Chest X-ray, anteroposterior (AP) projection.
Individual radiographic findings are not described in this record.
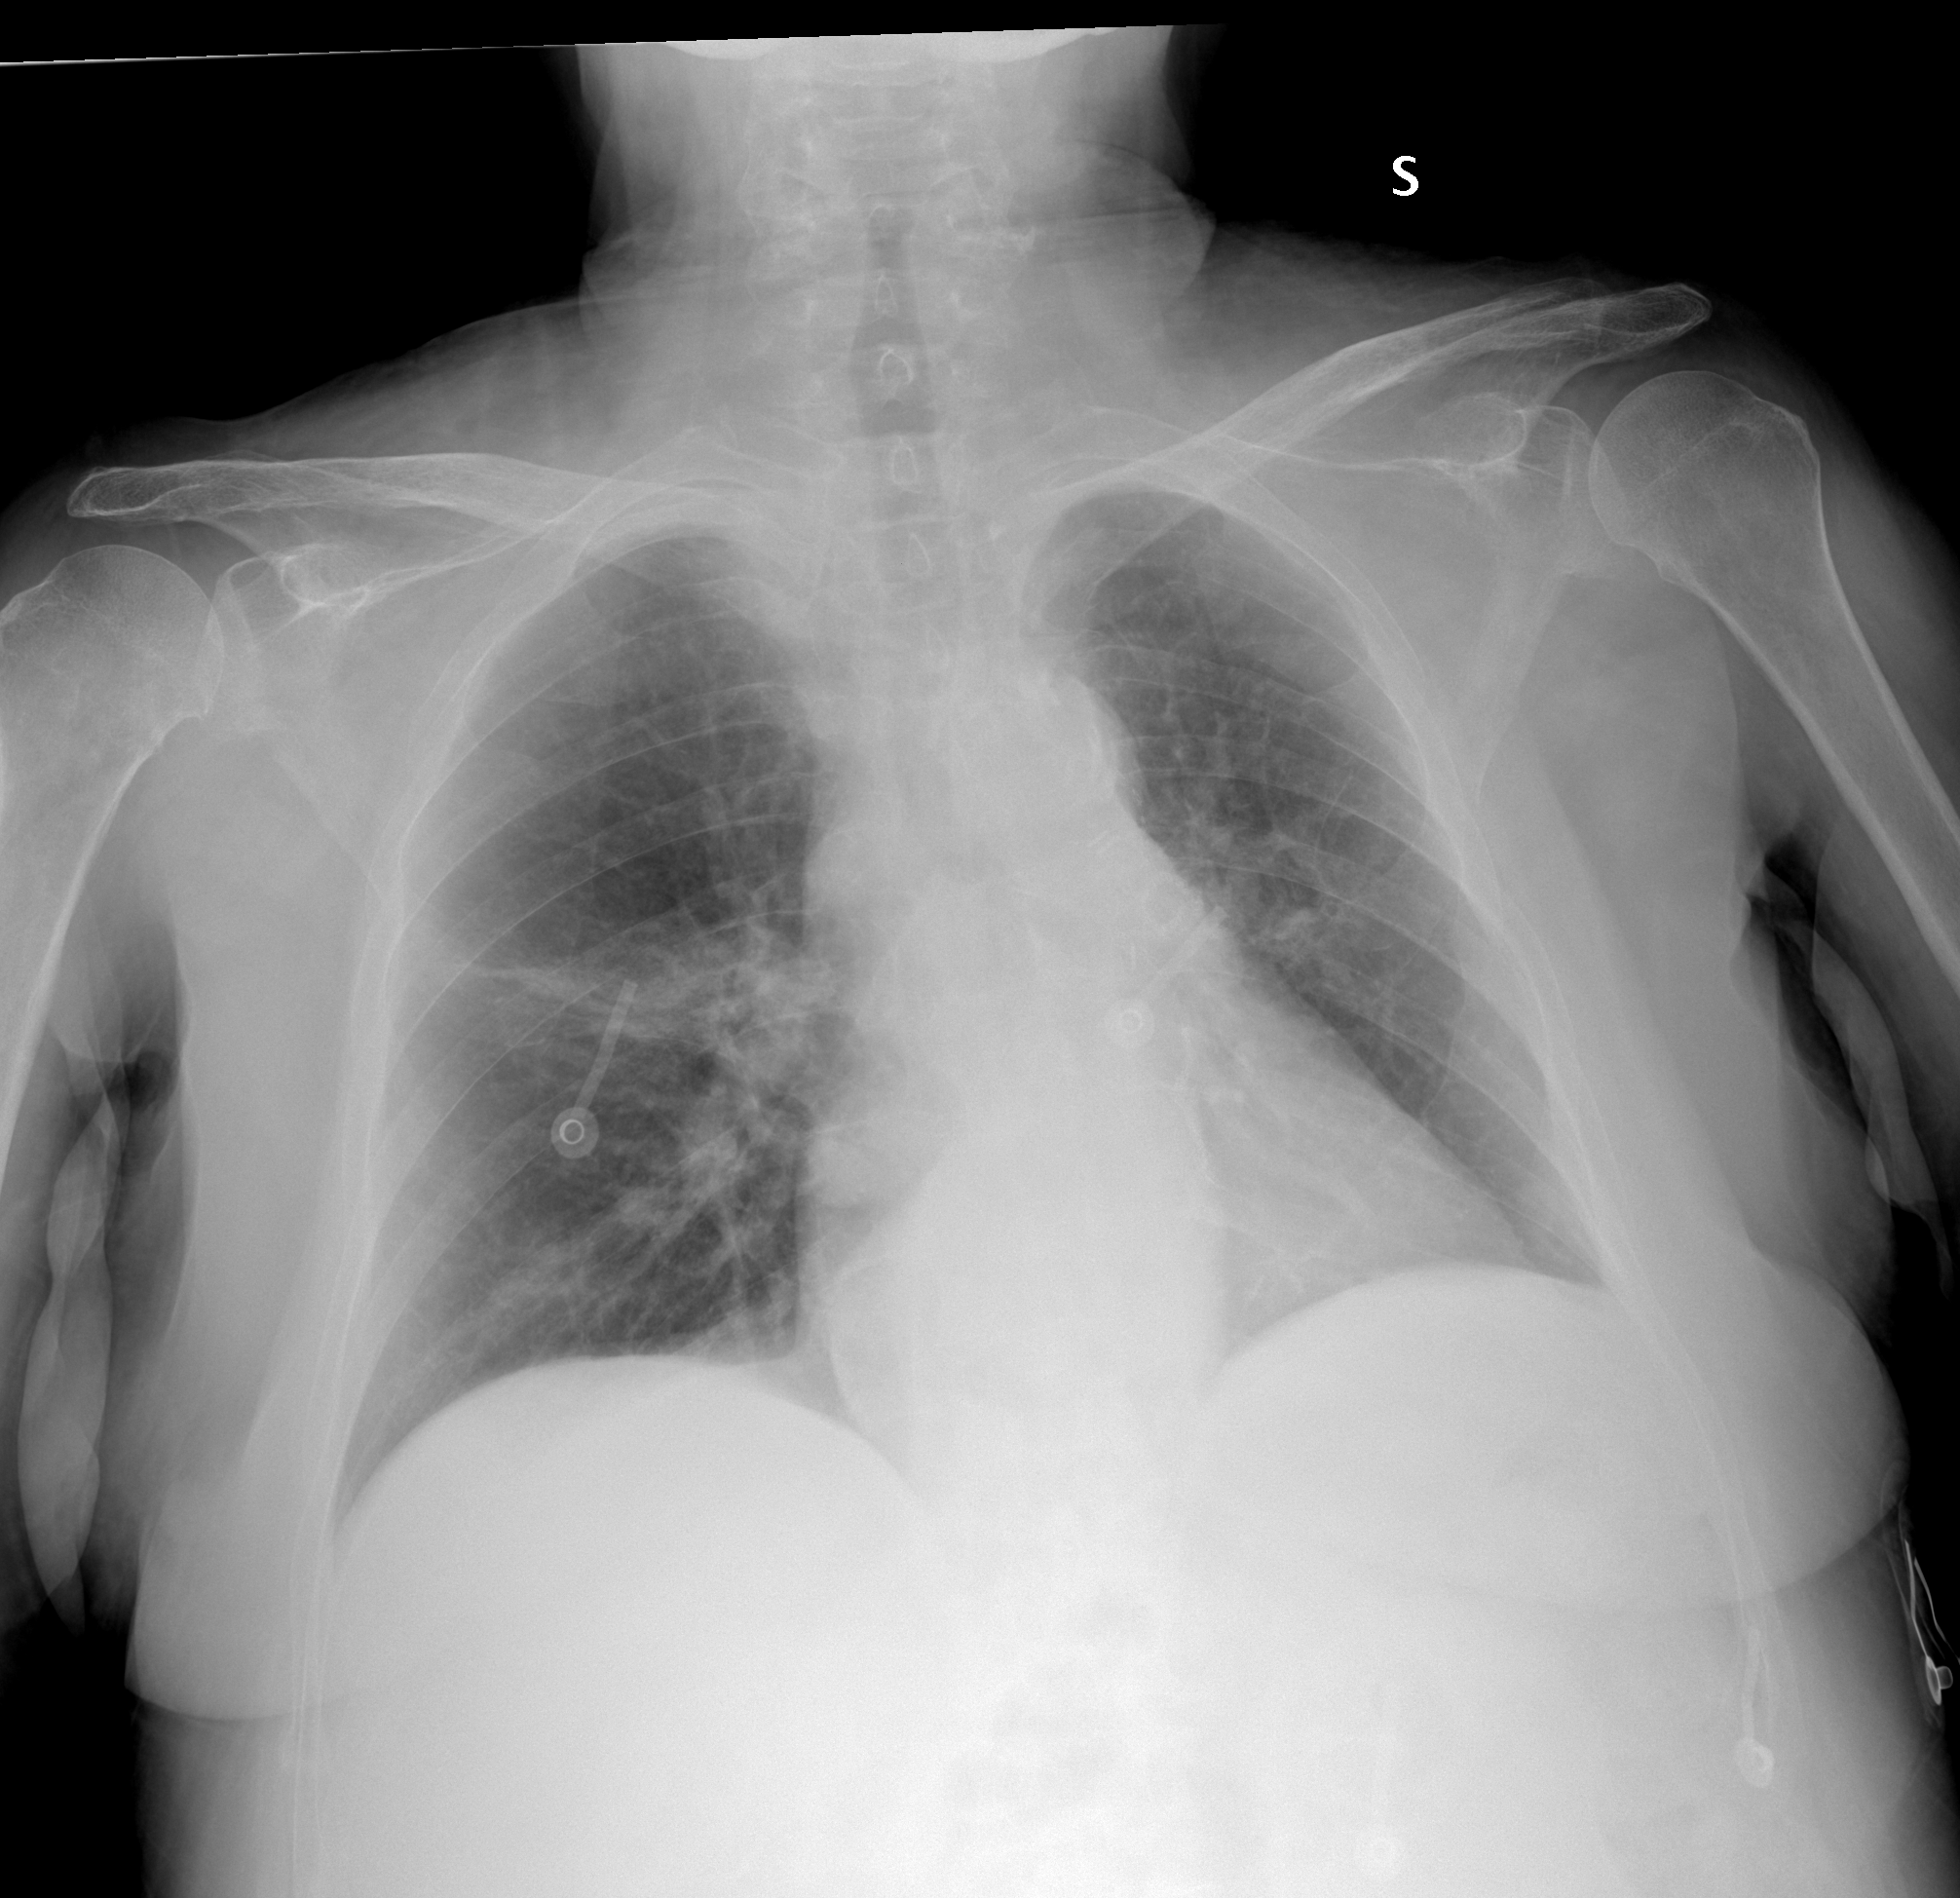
{
  "covid19_swab": "negative",
  "recorded_assessment": "abnormal finding present"
}